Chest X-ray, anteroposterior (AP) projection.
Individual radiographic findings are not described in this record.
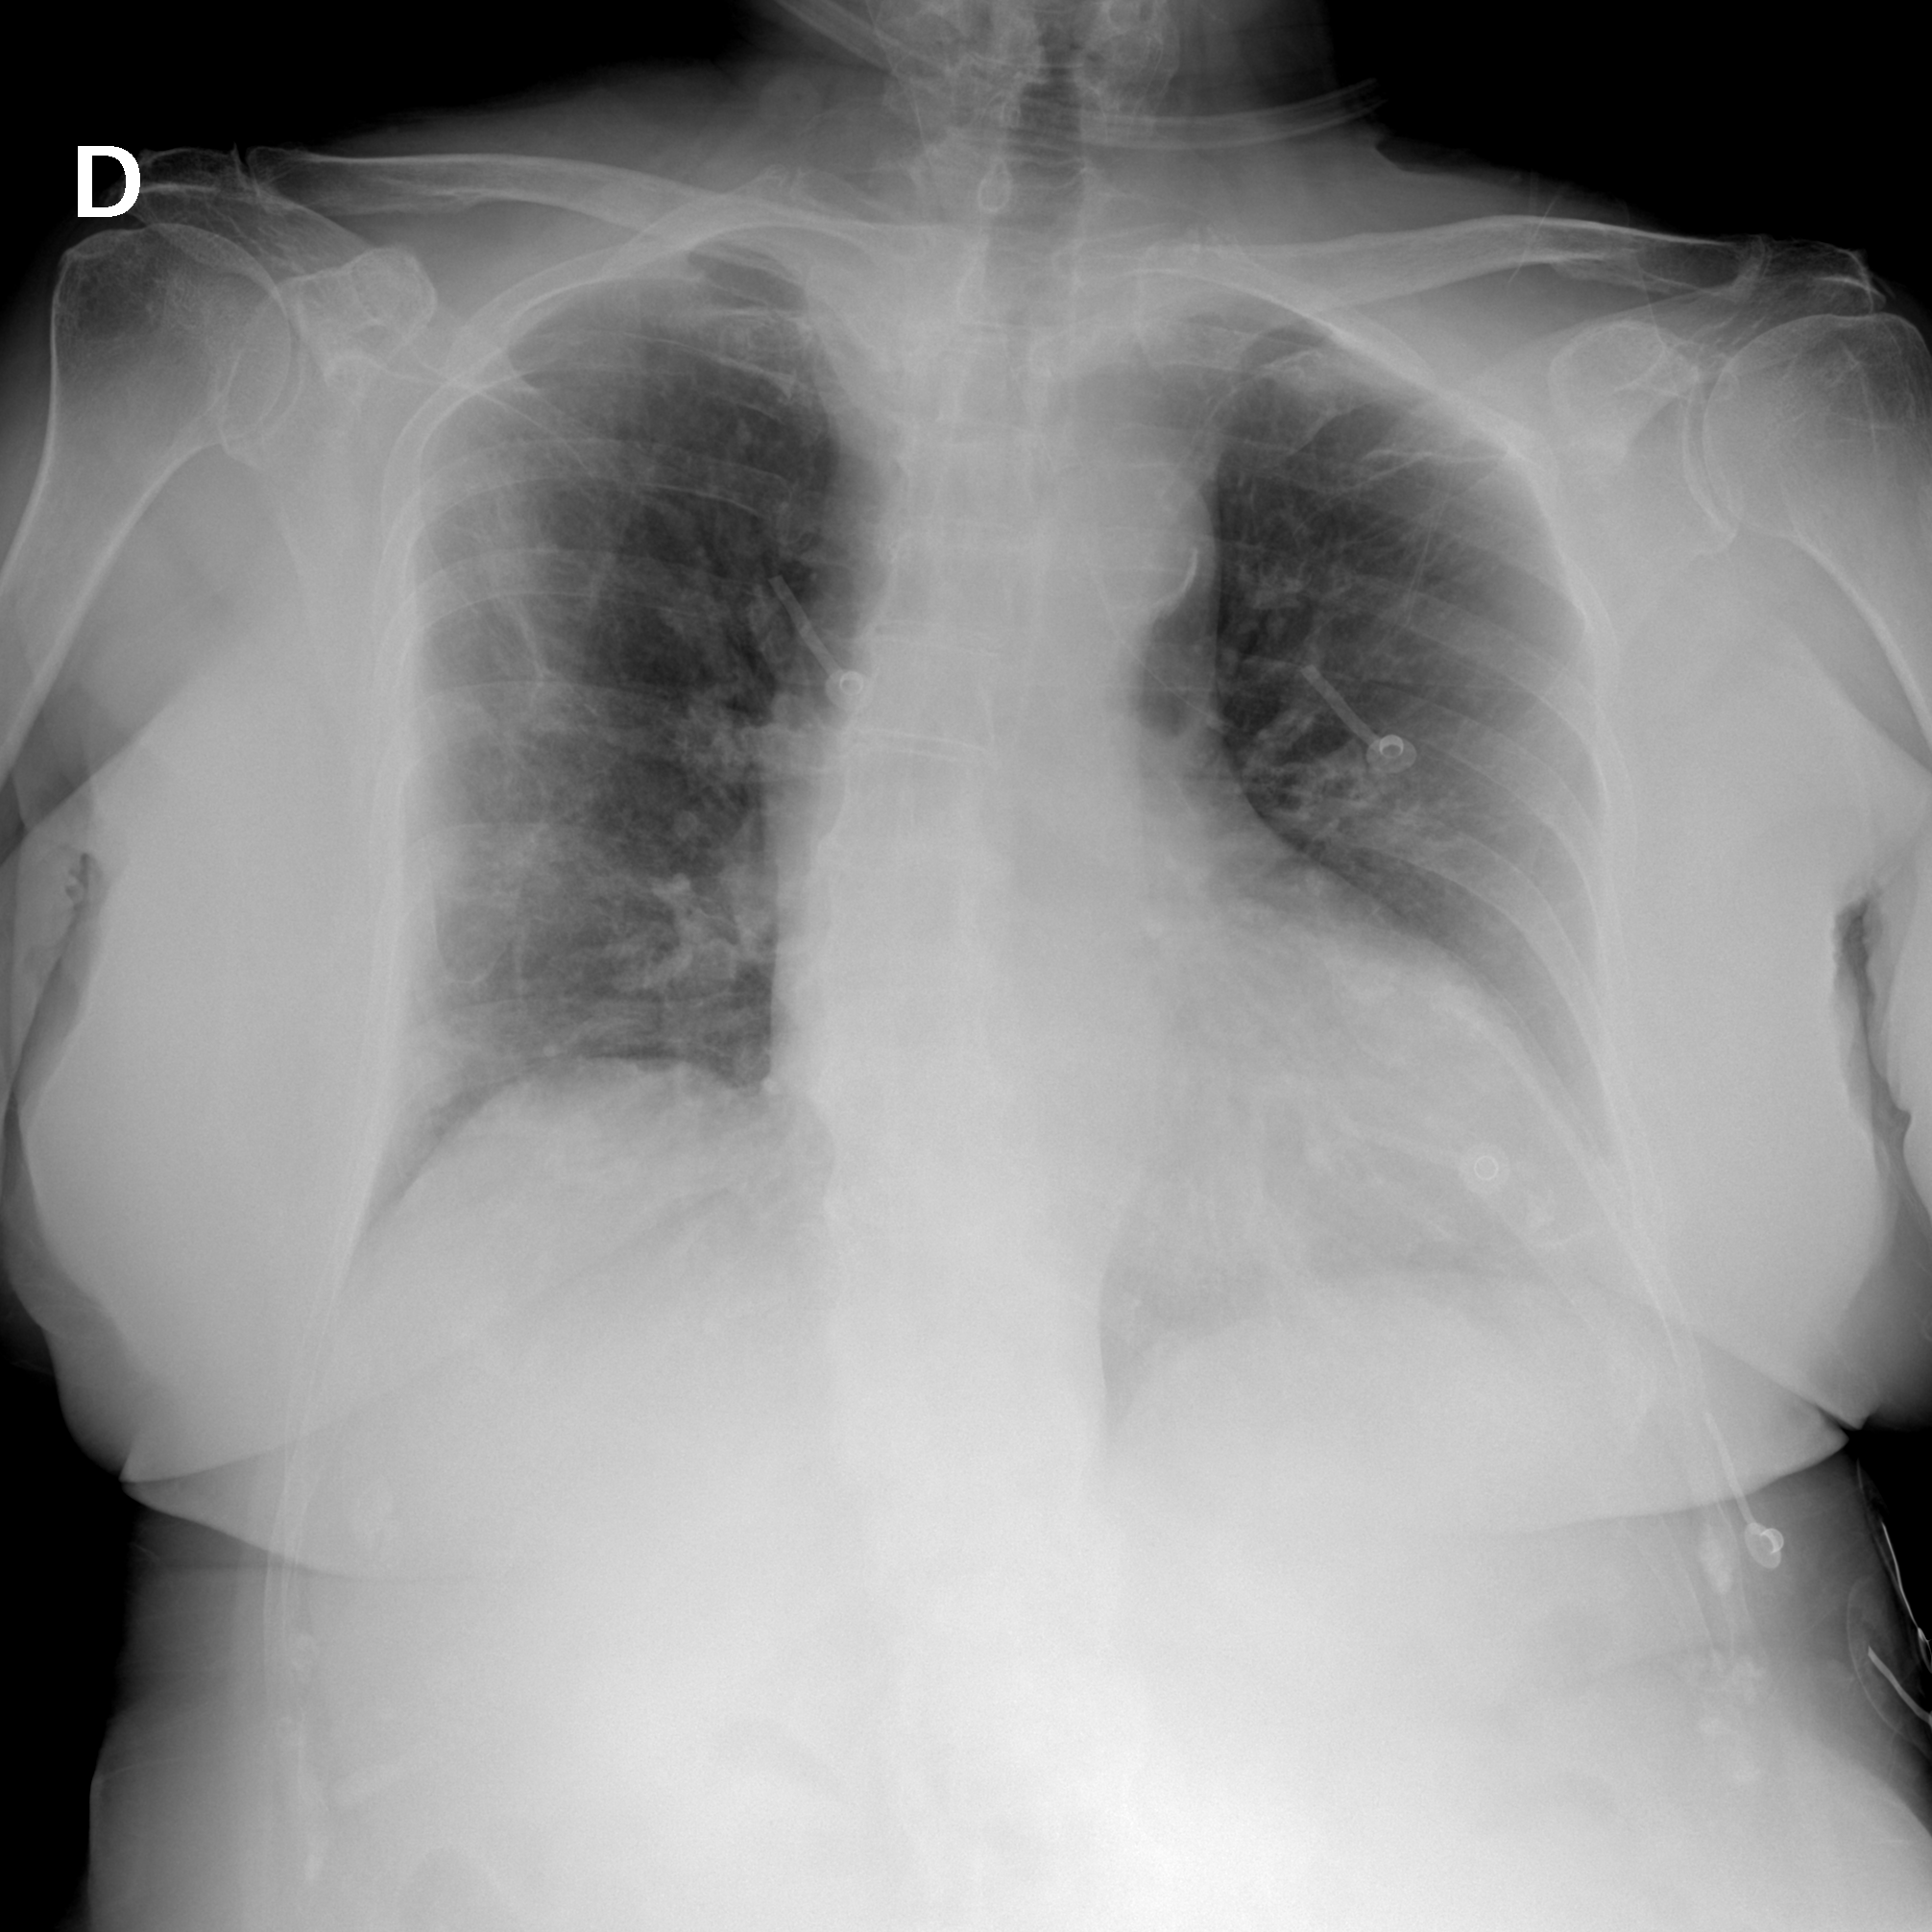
{"sars_cov_2_swab": "positive (virus detected)"}